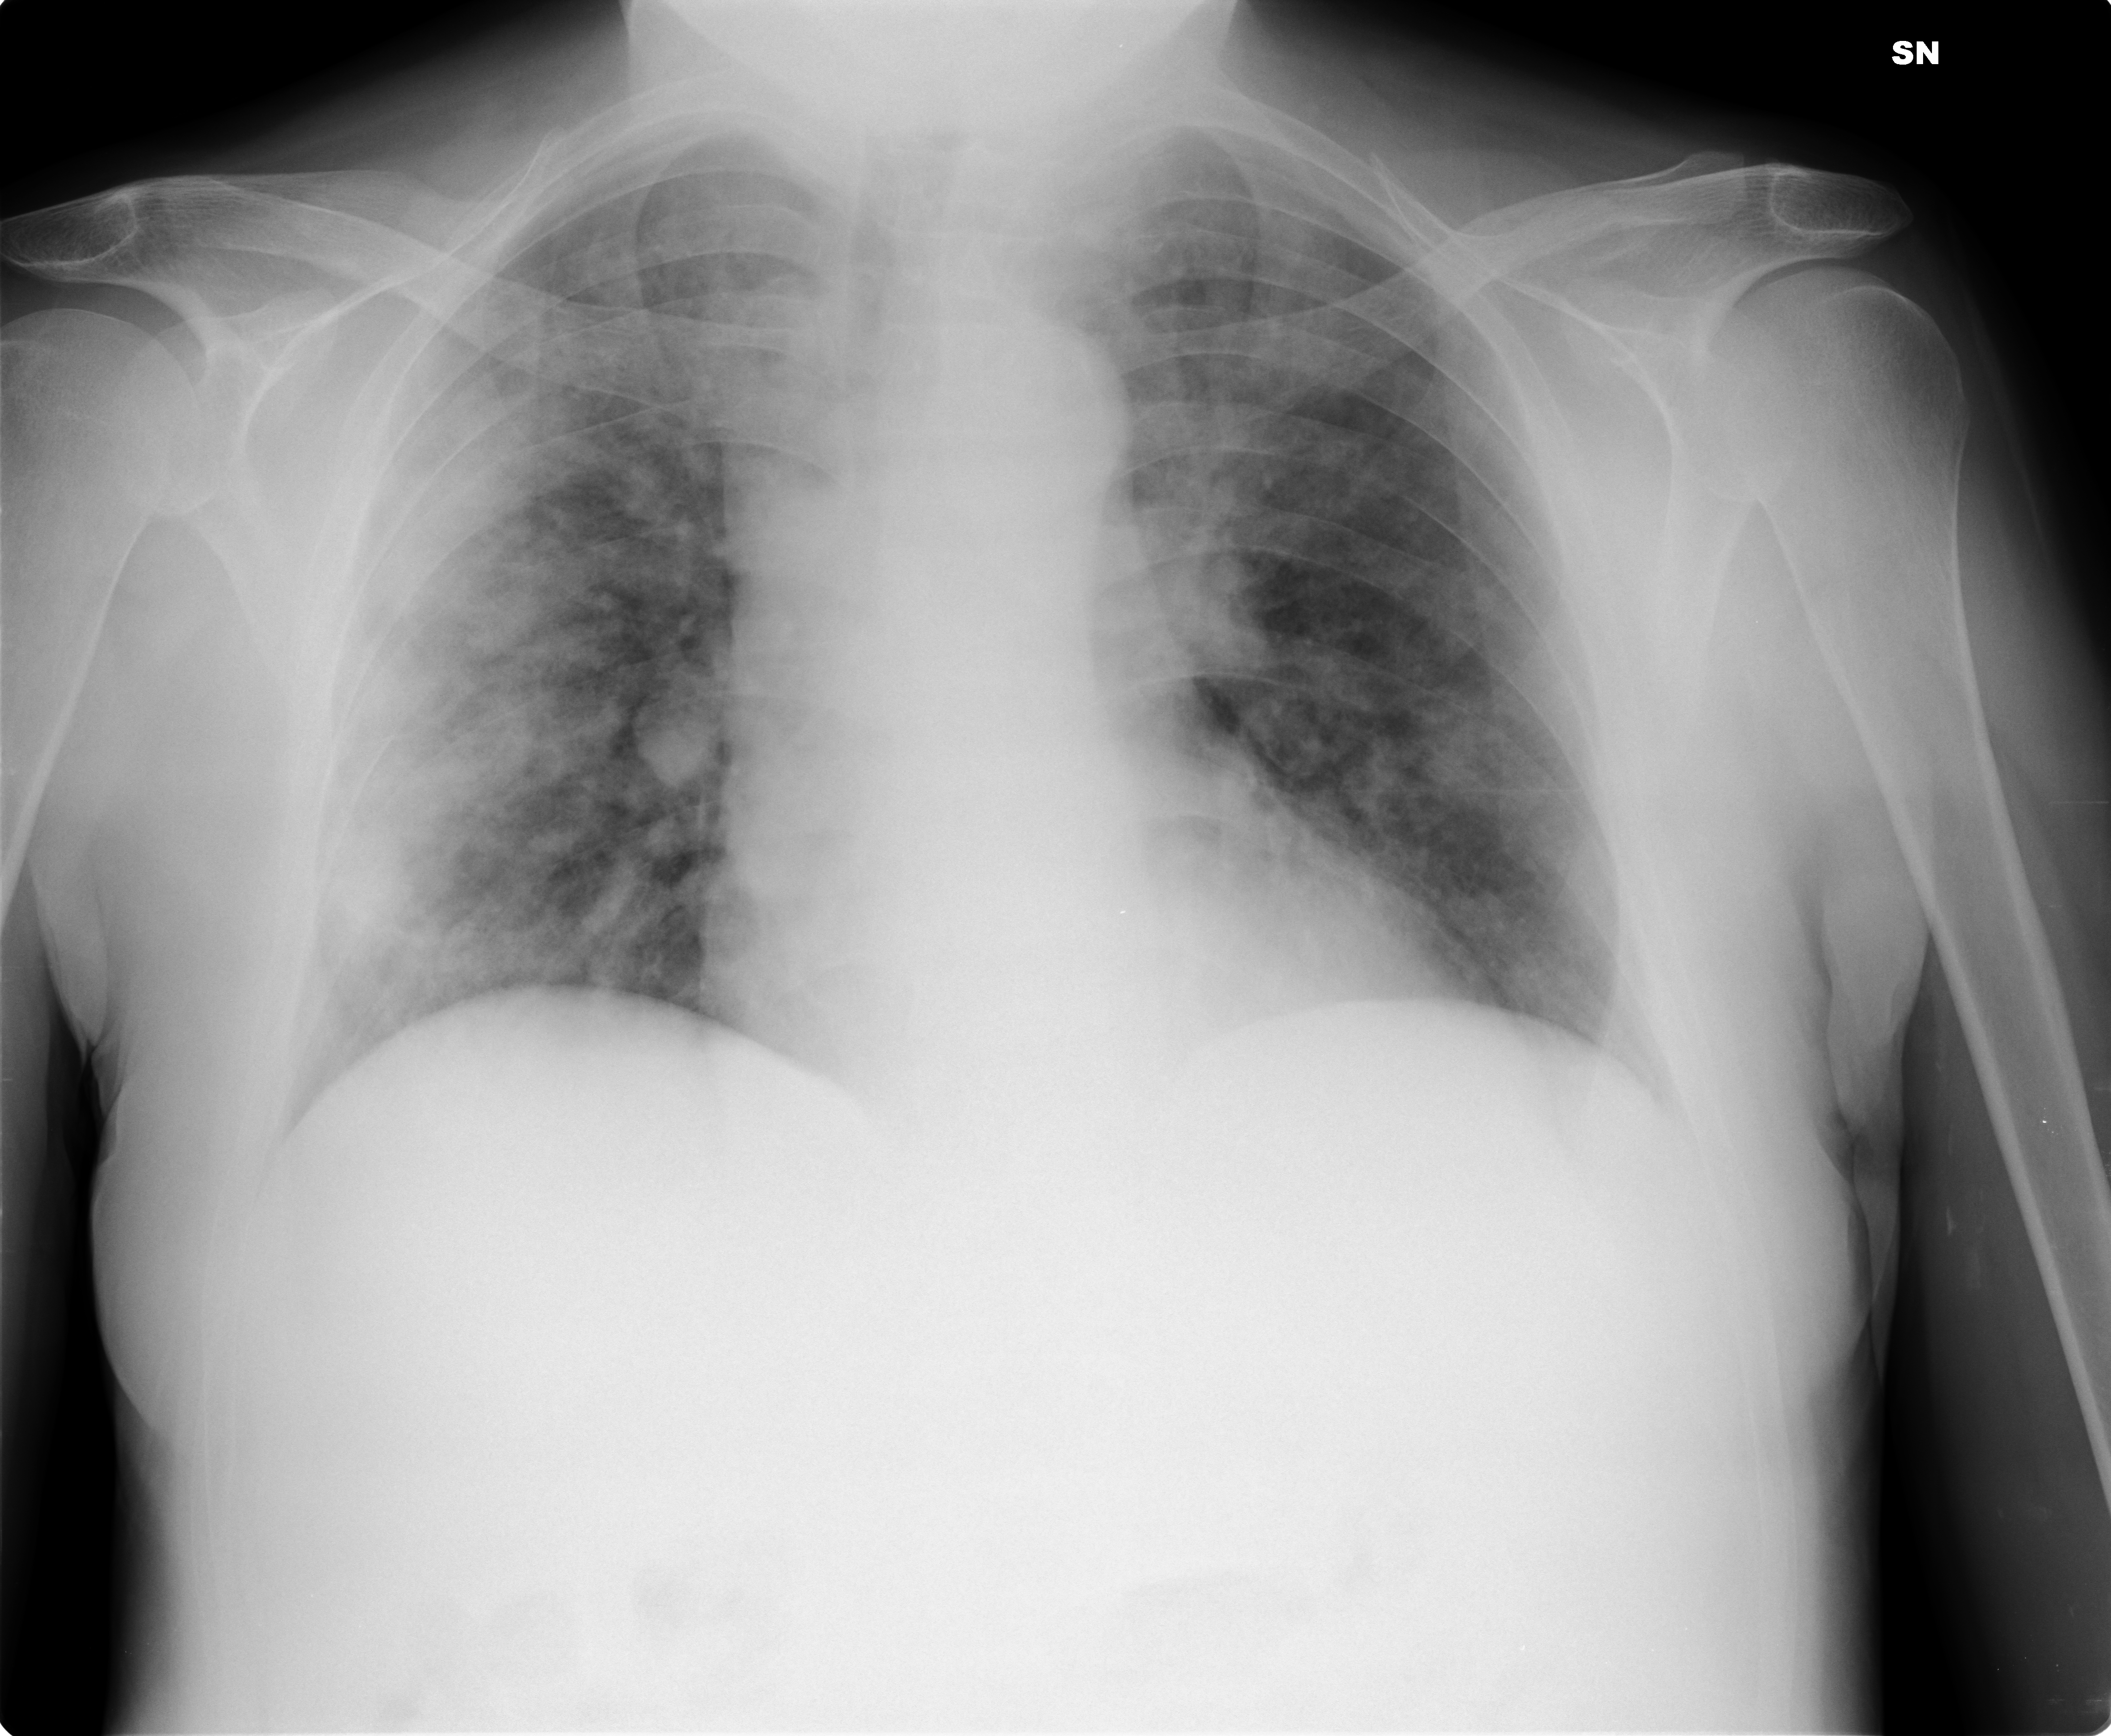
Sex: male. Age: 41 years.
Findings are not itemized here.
Chest X-ray.
On radiologist review, at least one radiological finding was present.
The patient's COVID-19 swab test came back positive.